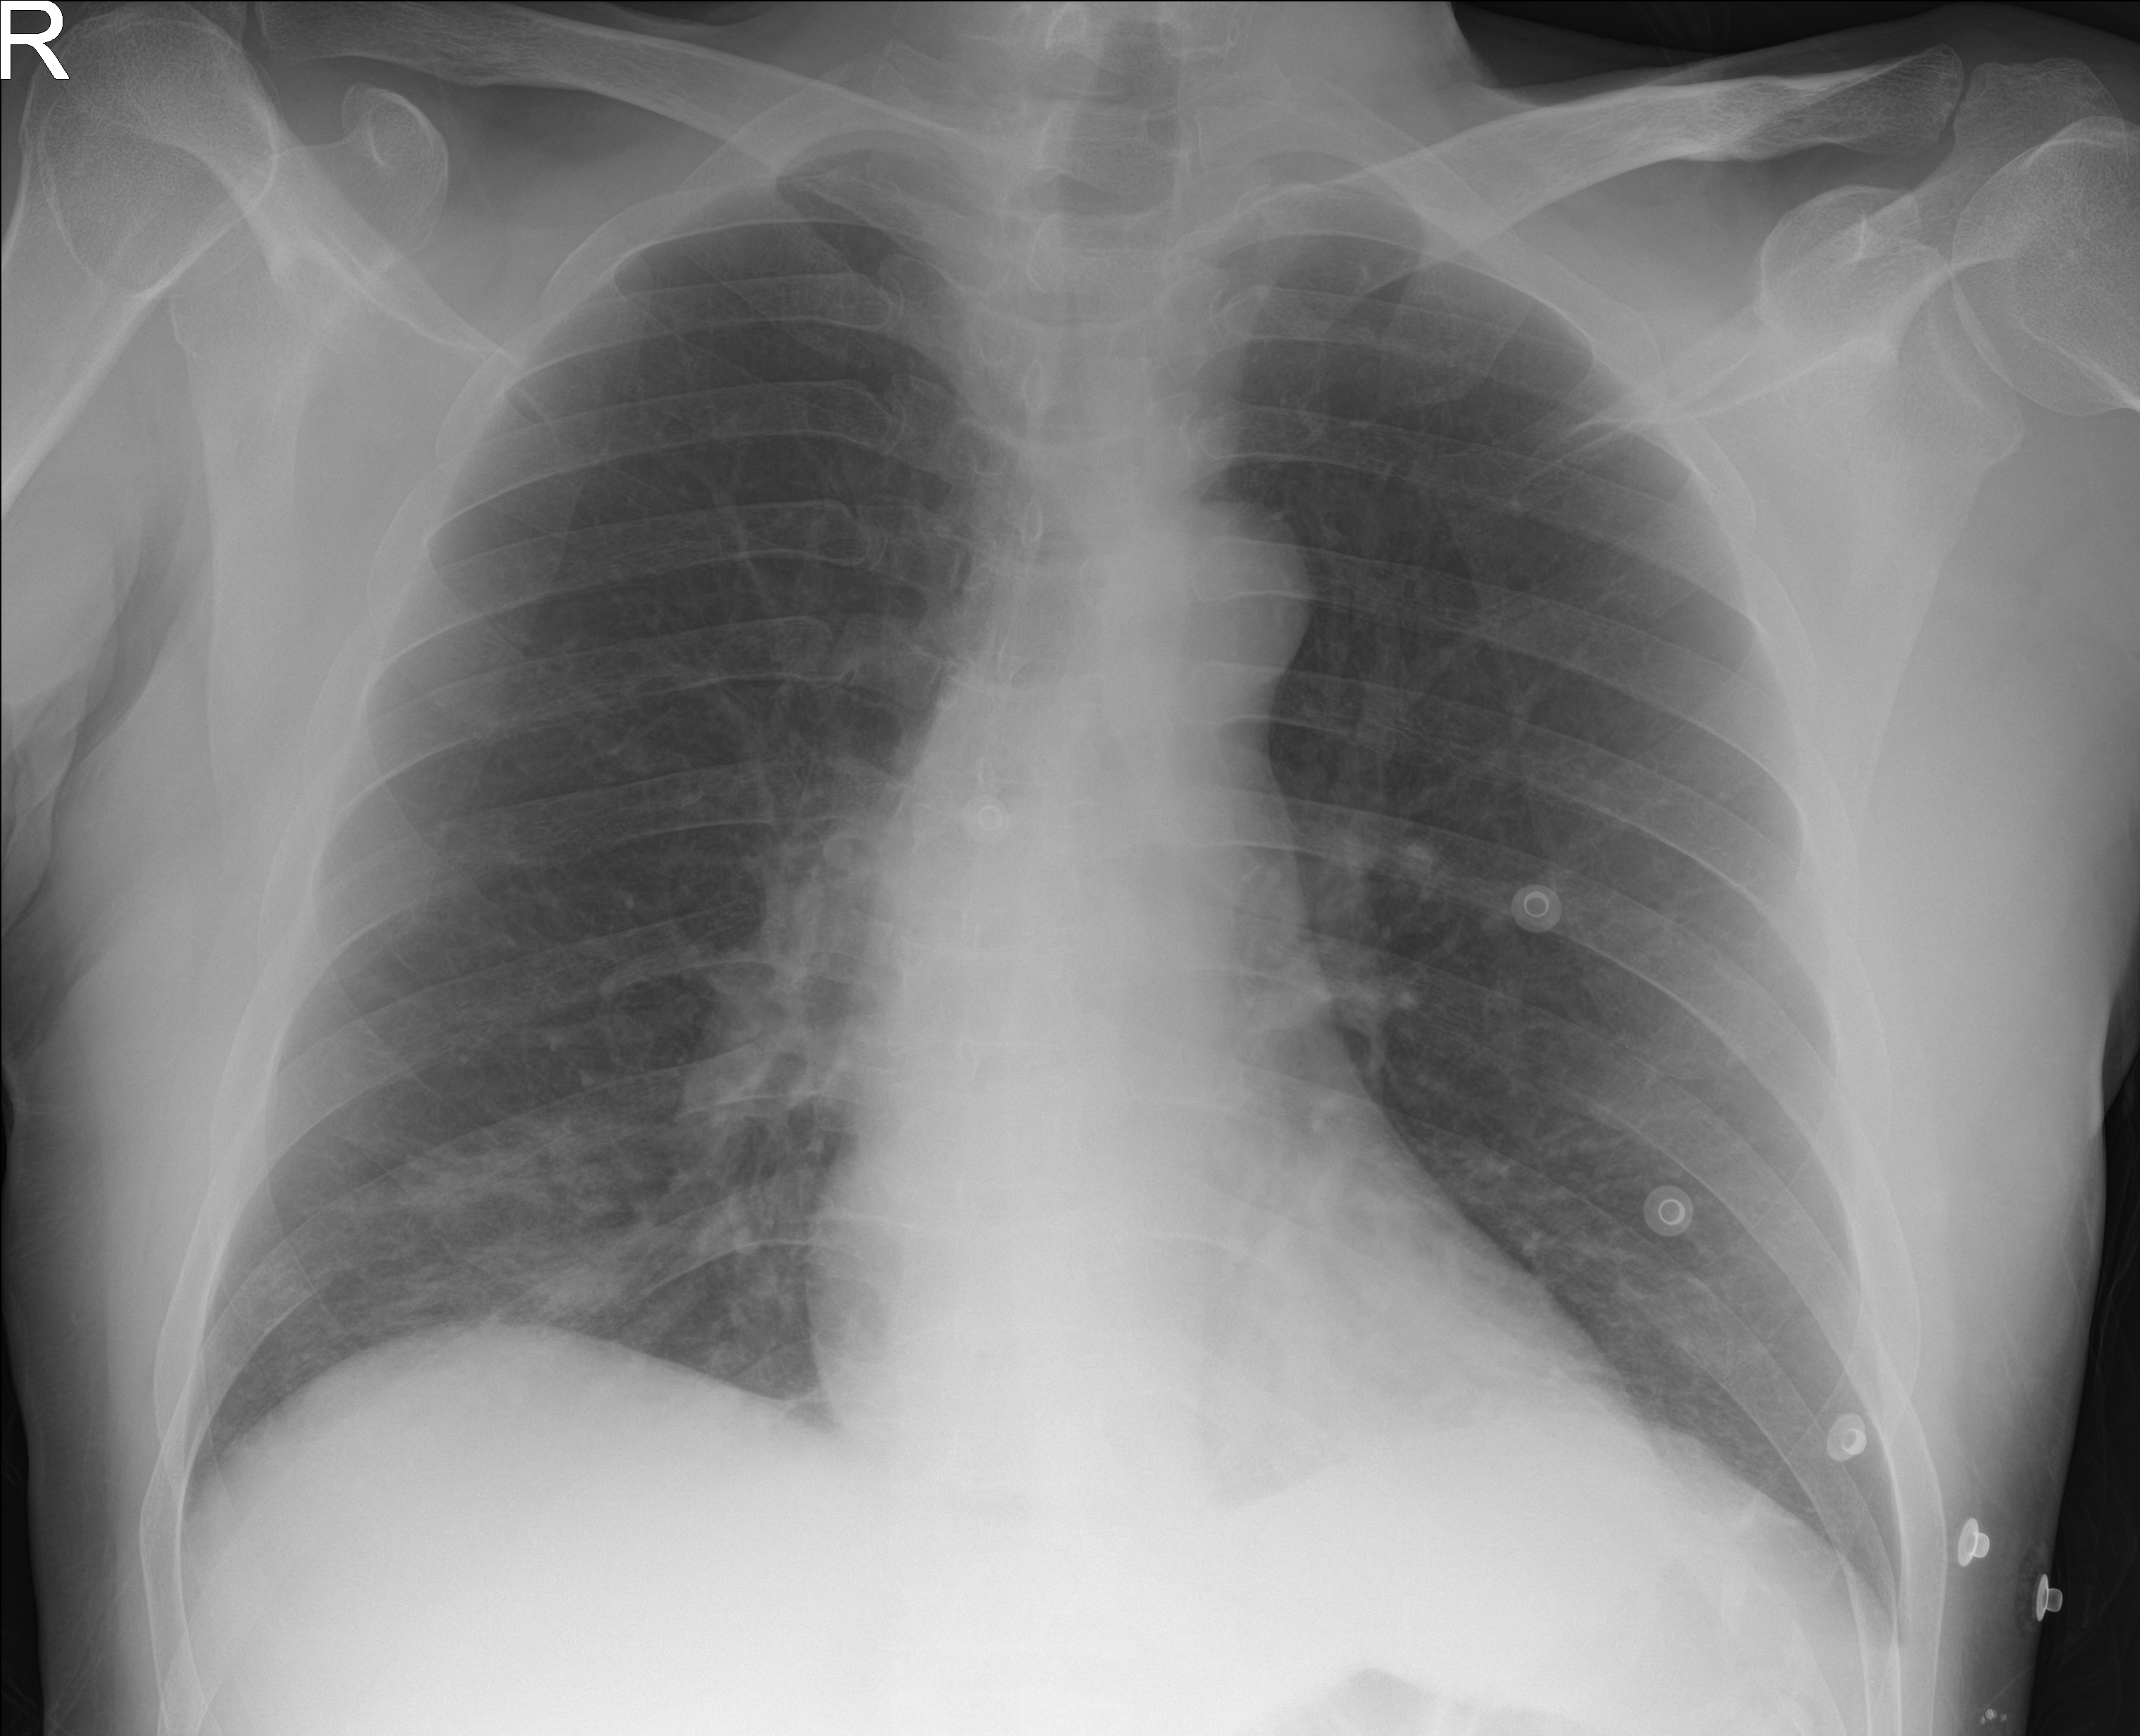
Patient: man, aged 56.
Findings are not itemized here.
CXR, AP.
COVID-19 swab result:
Positive (virus detected).